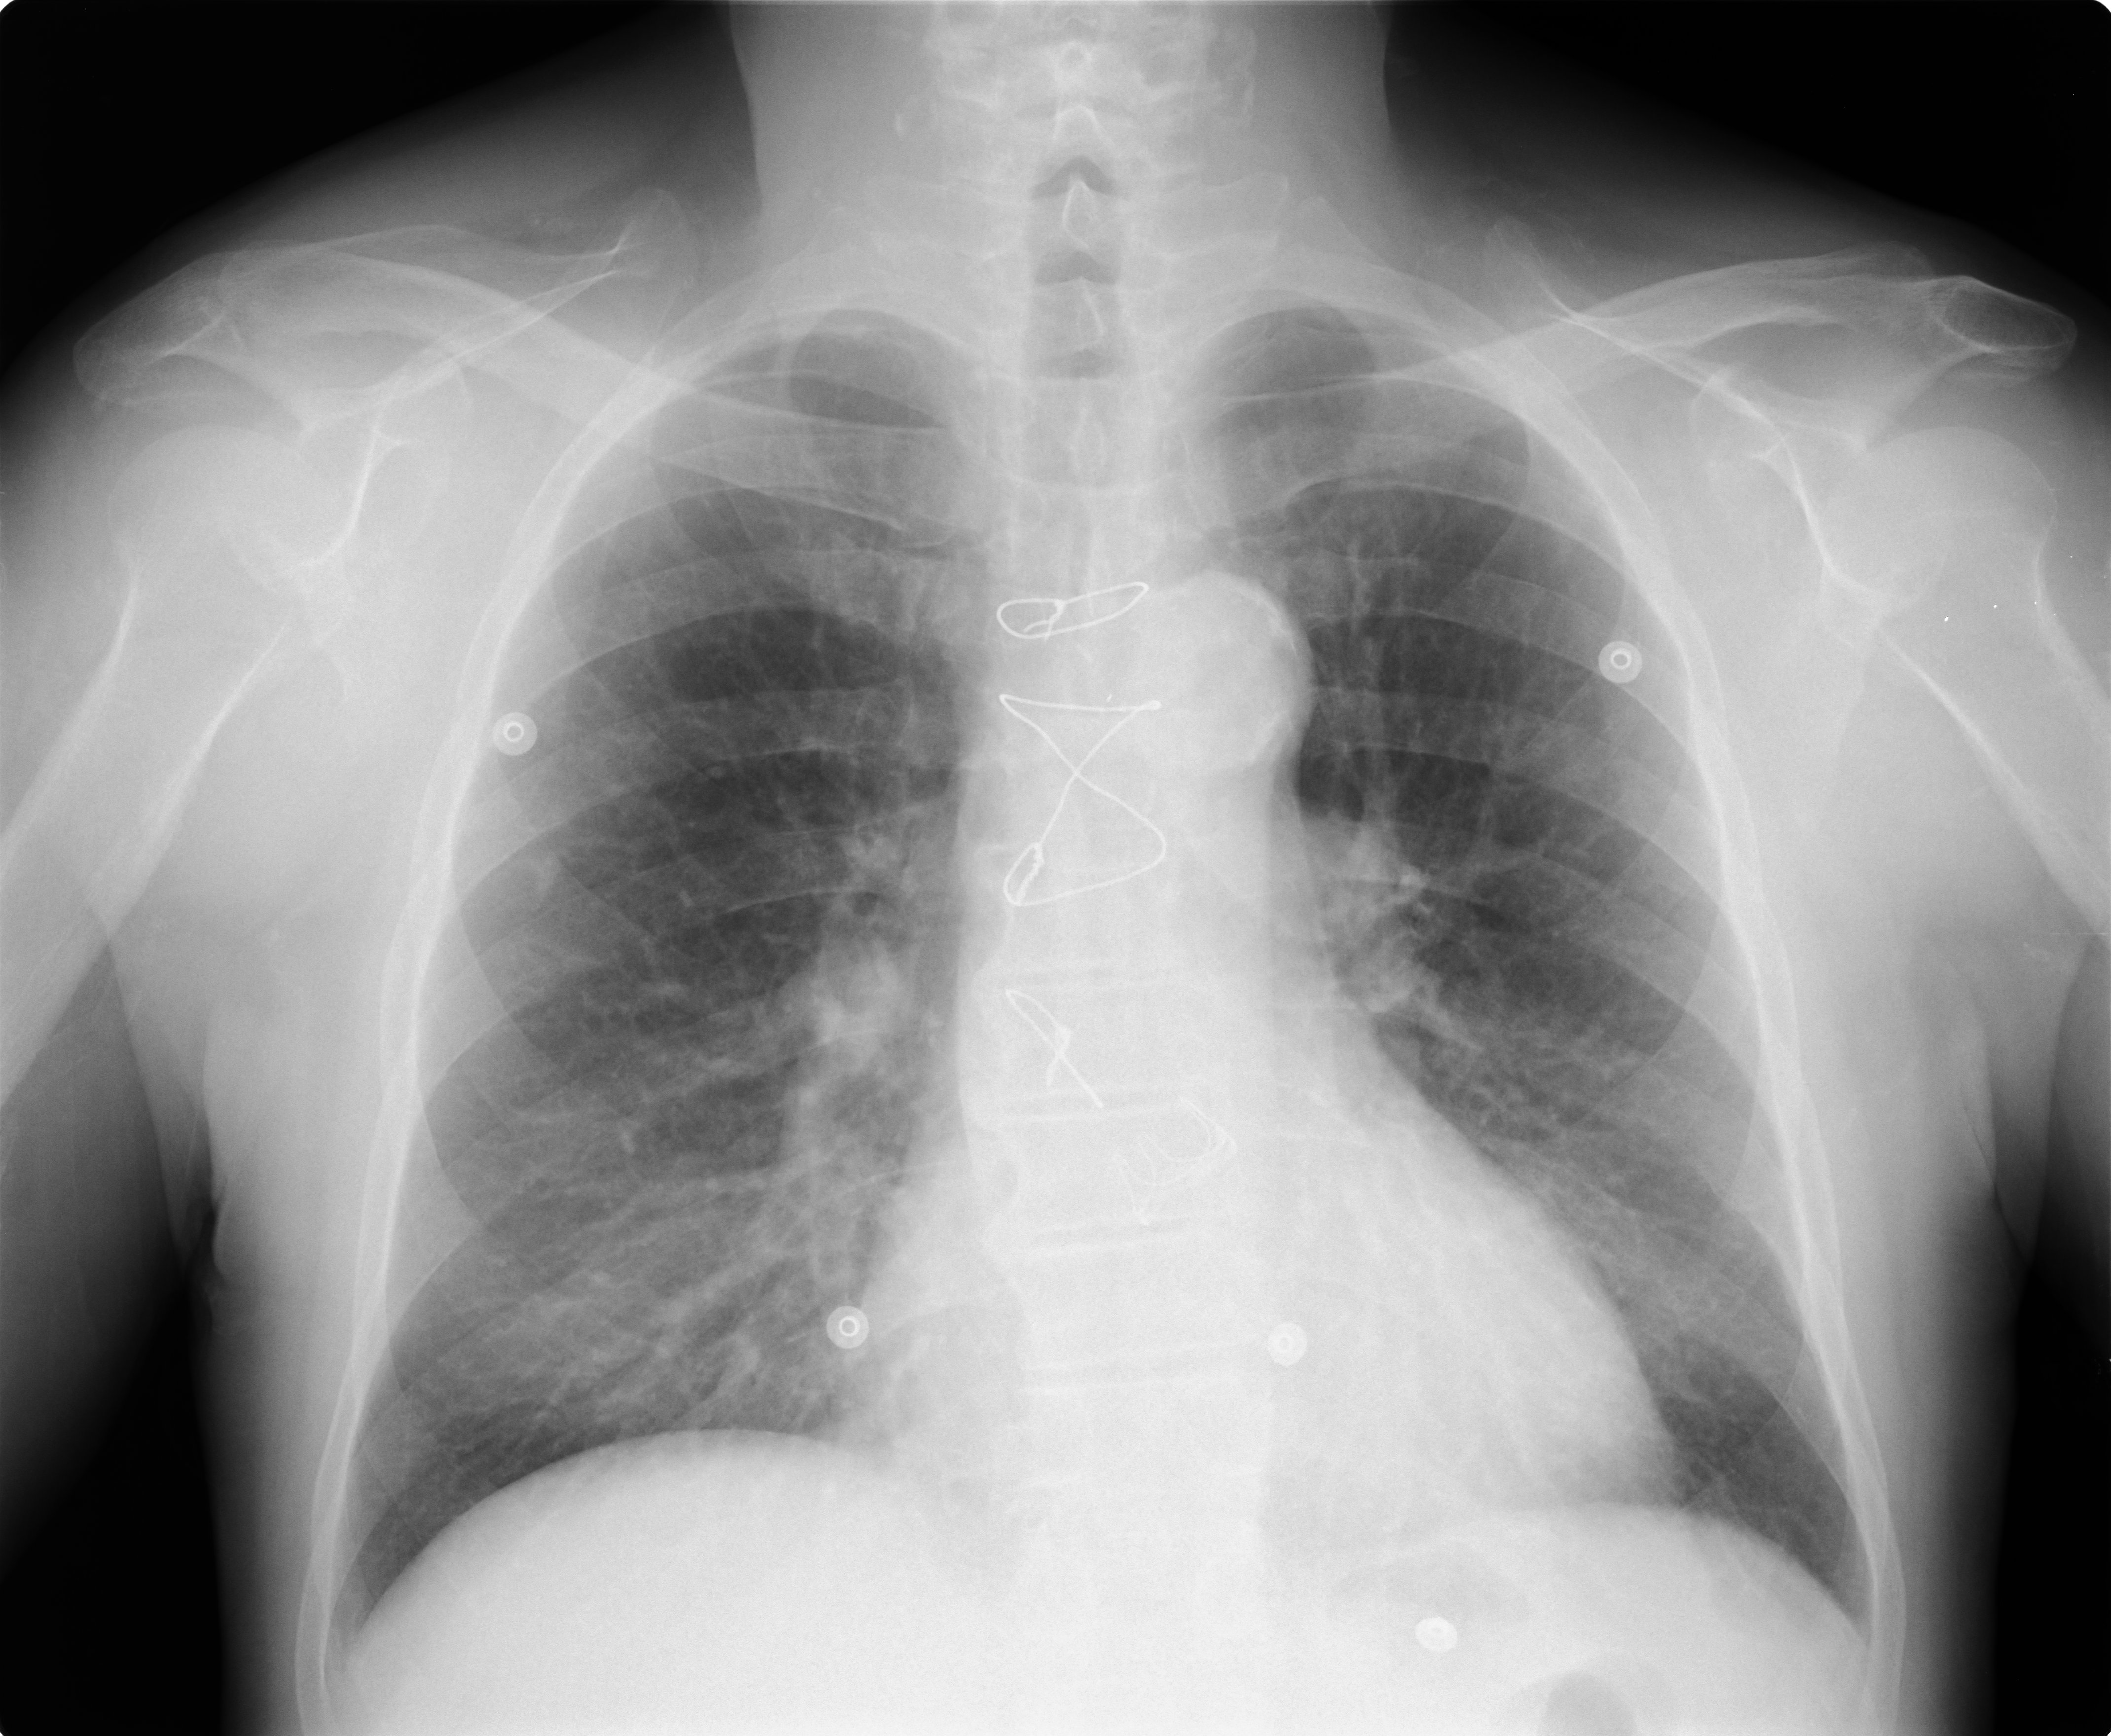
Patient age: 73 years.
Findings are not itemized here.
Examination: chest radiograph
Sex: male
COVID-19 swab: negative
Radiologist review: radiological finding recorded